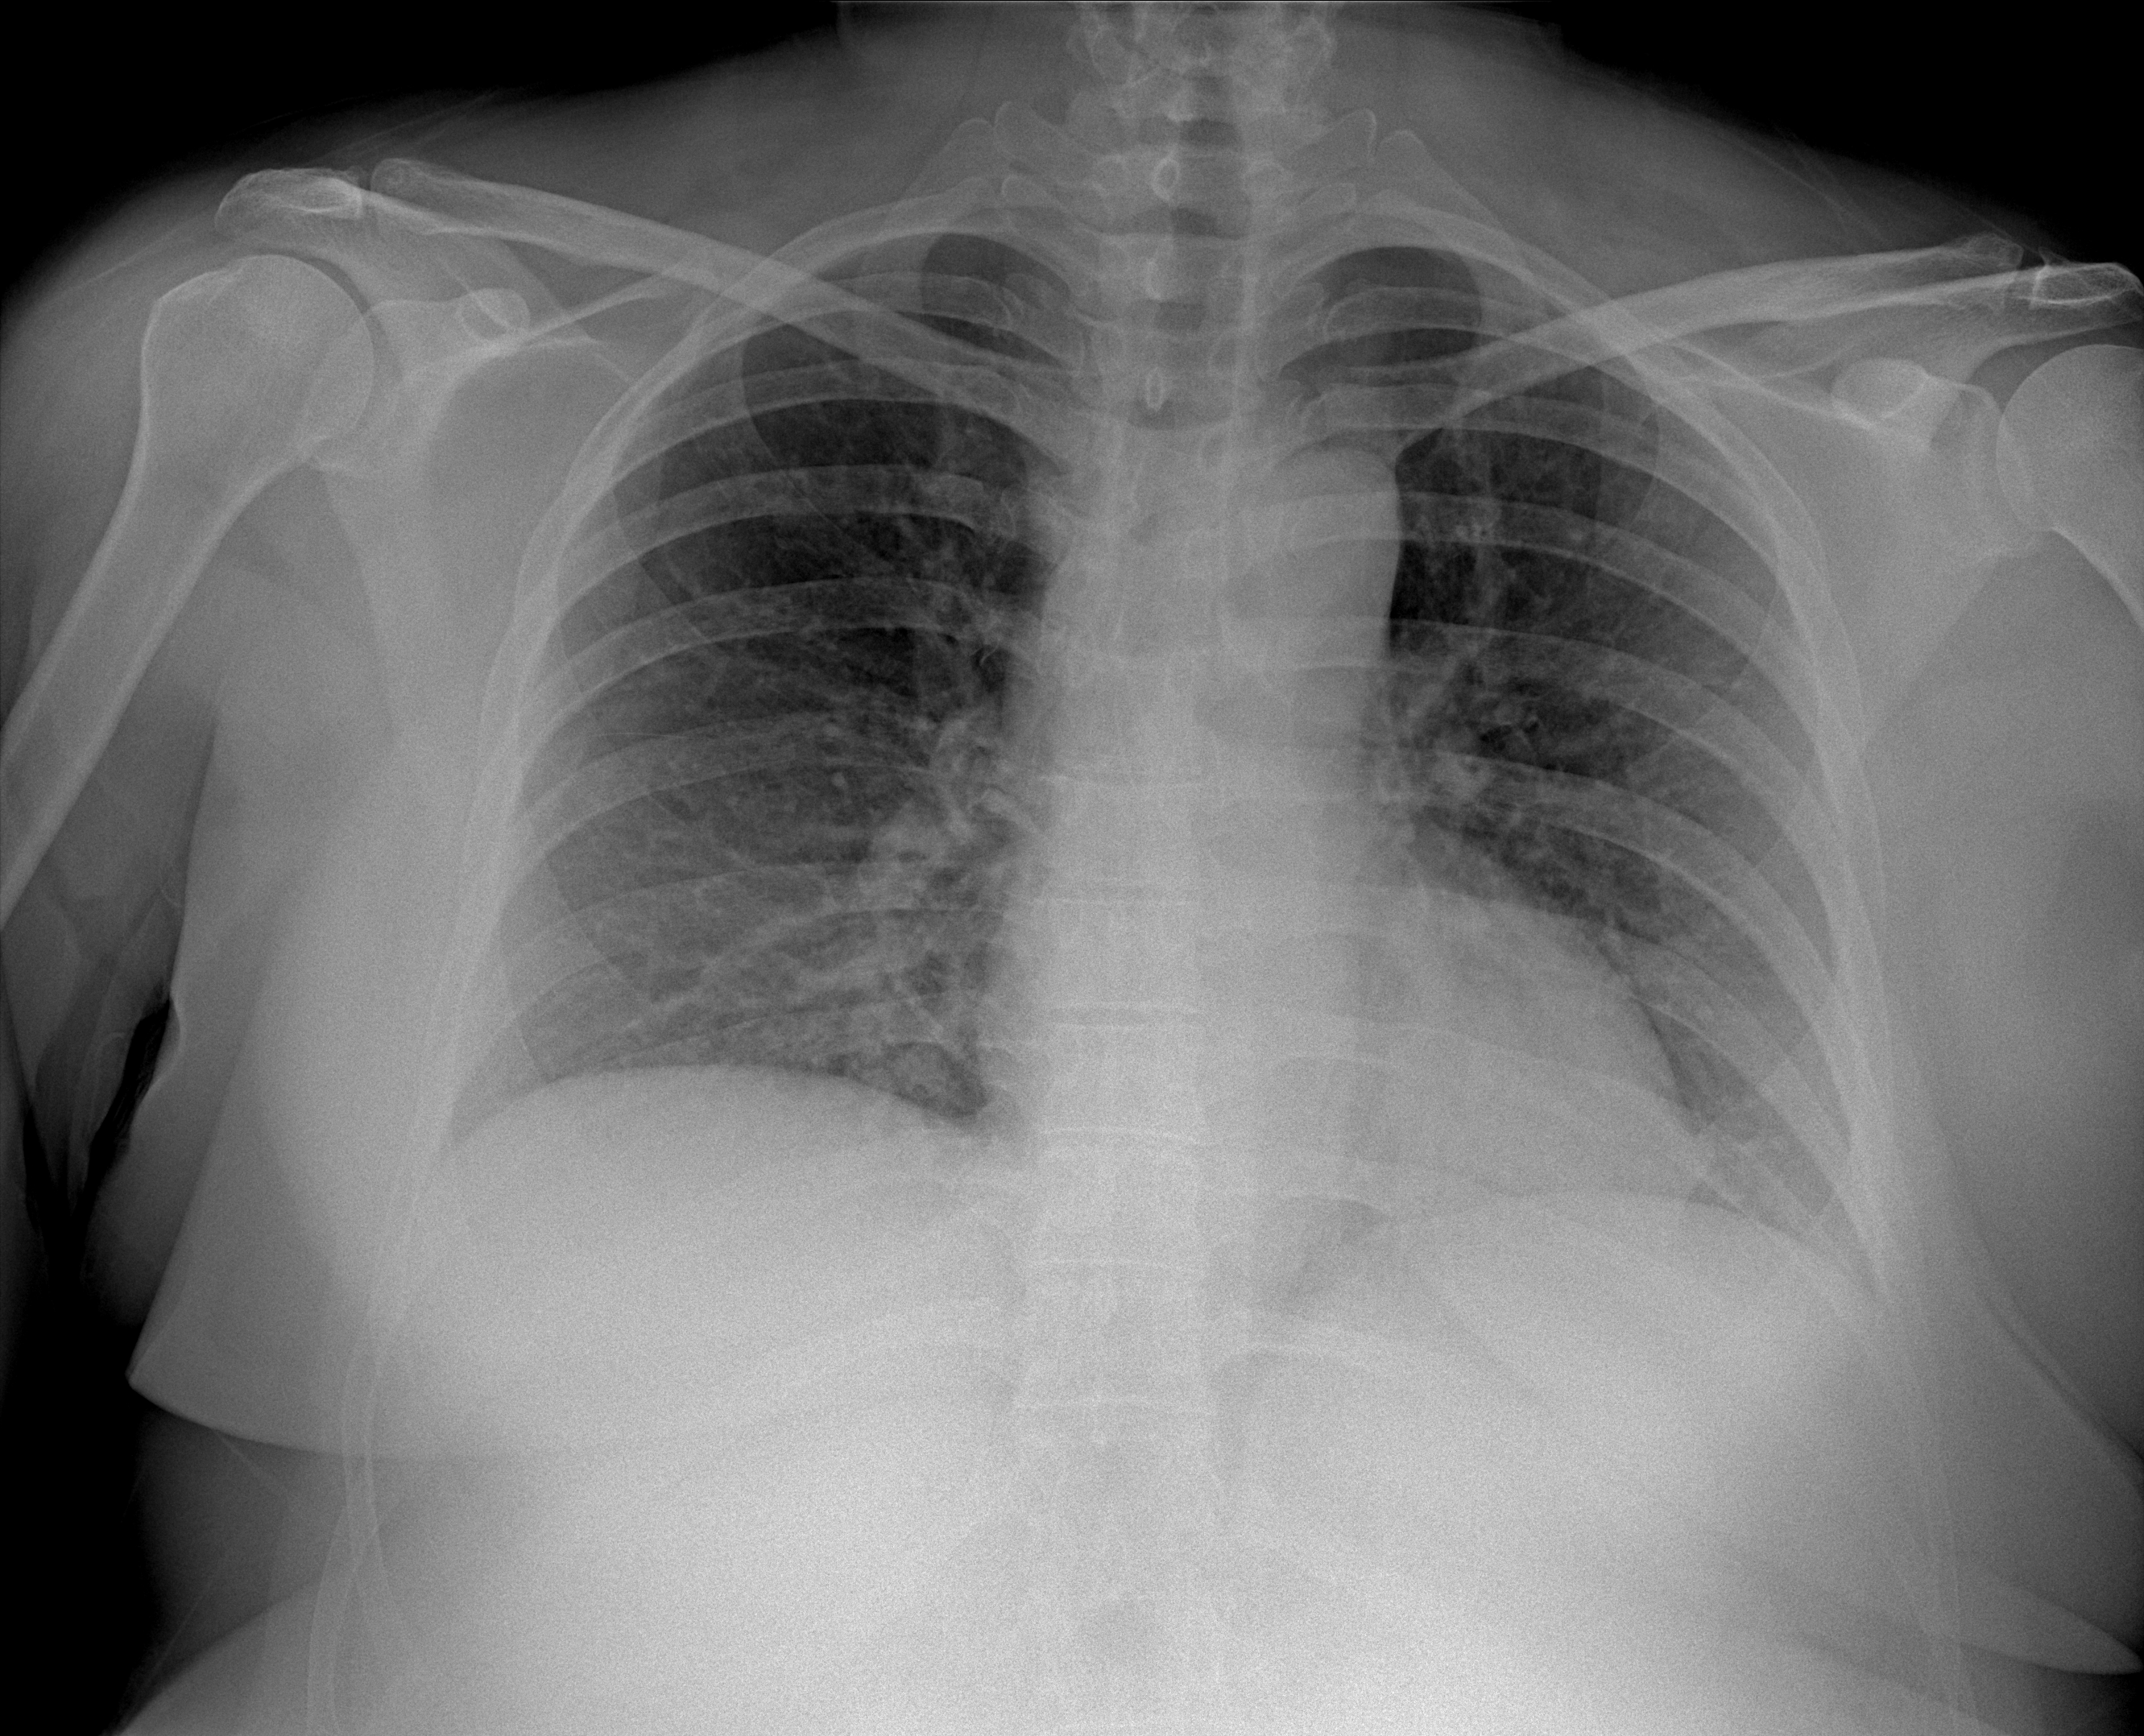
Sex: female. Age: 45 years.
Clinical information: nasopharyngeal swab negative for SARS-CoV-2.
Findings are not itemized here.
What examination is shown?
CXR, AP (anteroposterior).
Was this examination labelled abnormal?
No. Review by radiologists found no apparent lung pathology.